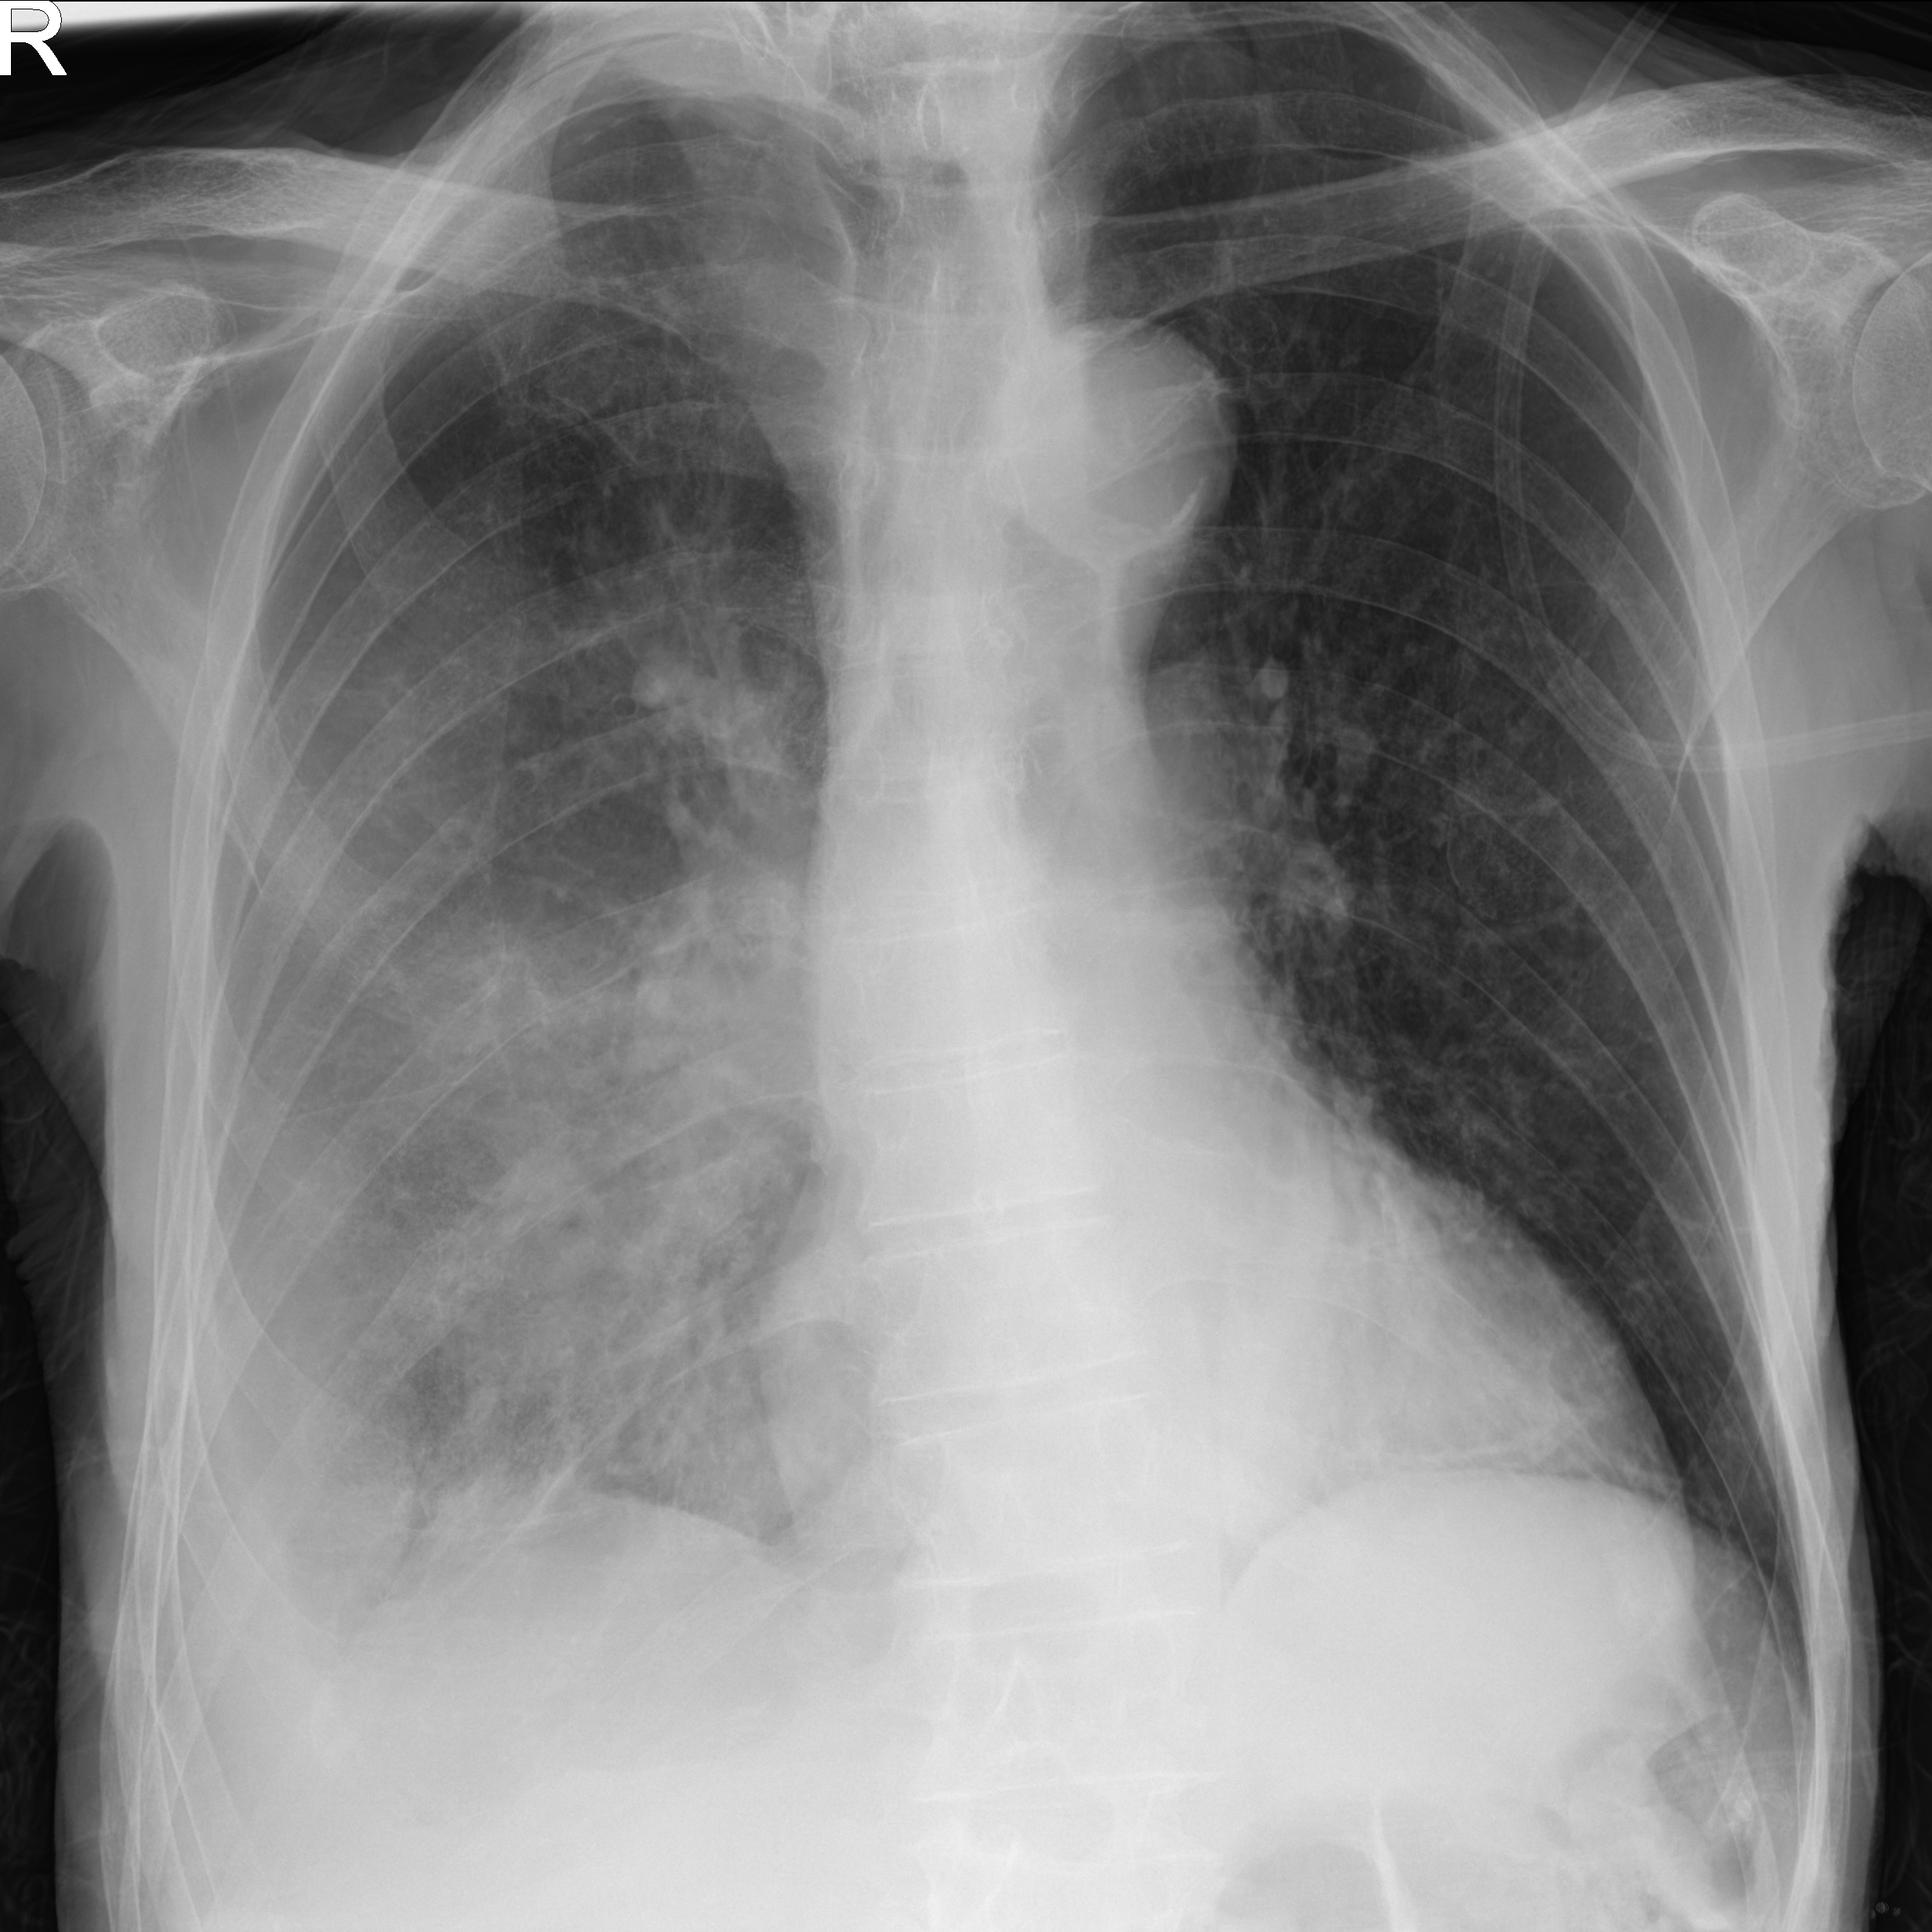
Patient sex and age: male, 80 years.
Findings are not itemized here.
CXR, AP (anteroposterior).
The nasopharyngeal swab was positive for SARS-CoV-2.